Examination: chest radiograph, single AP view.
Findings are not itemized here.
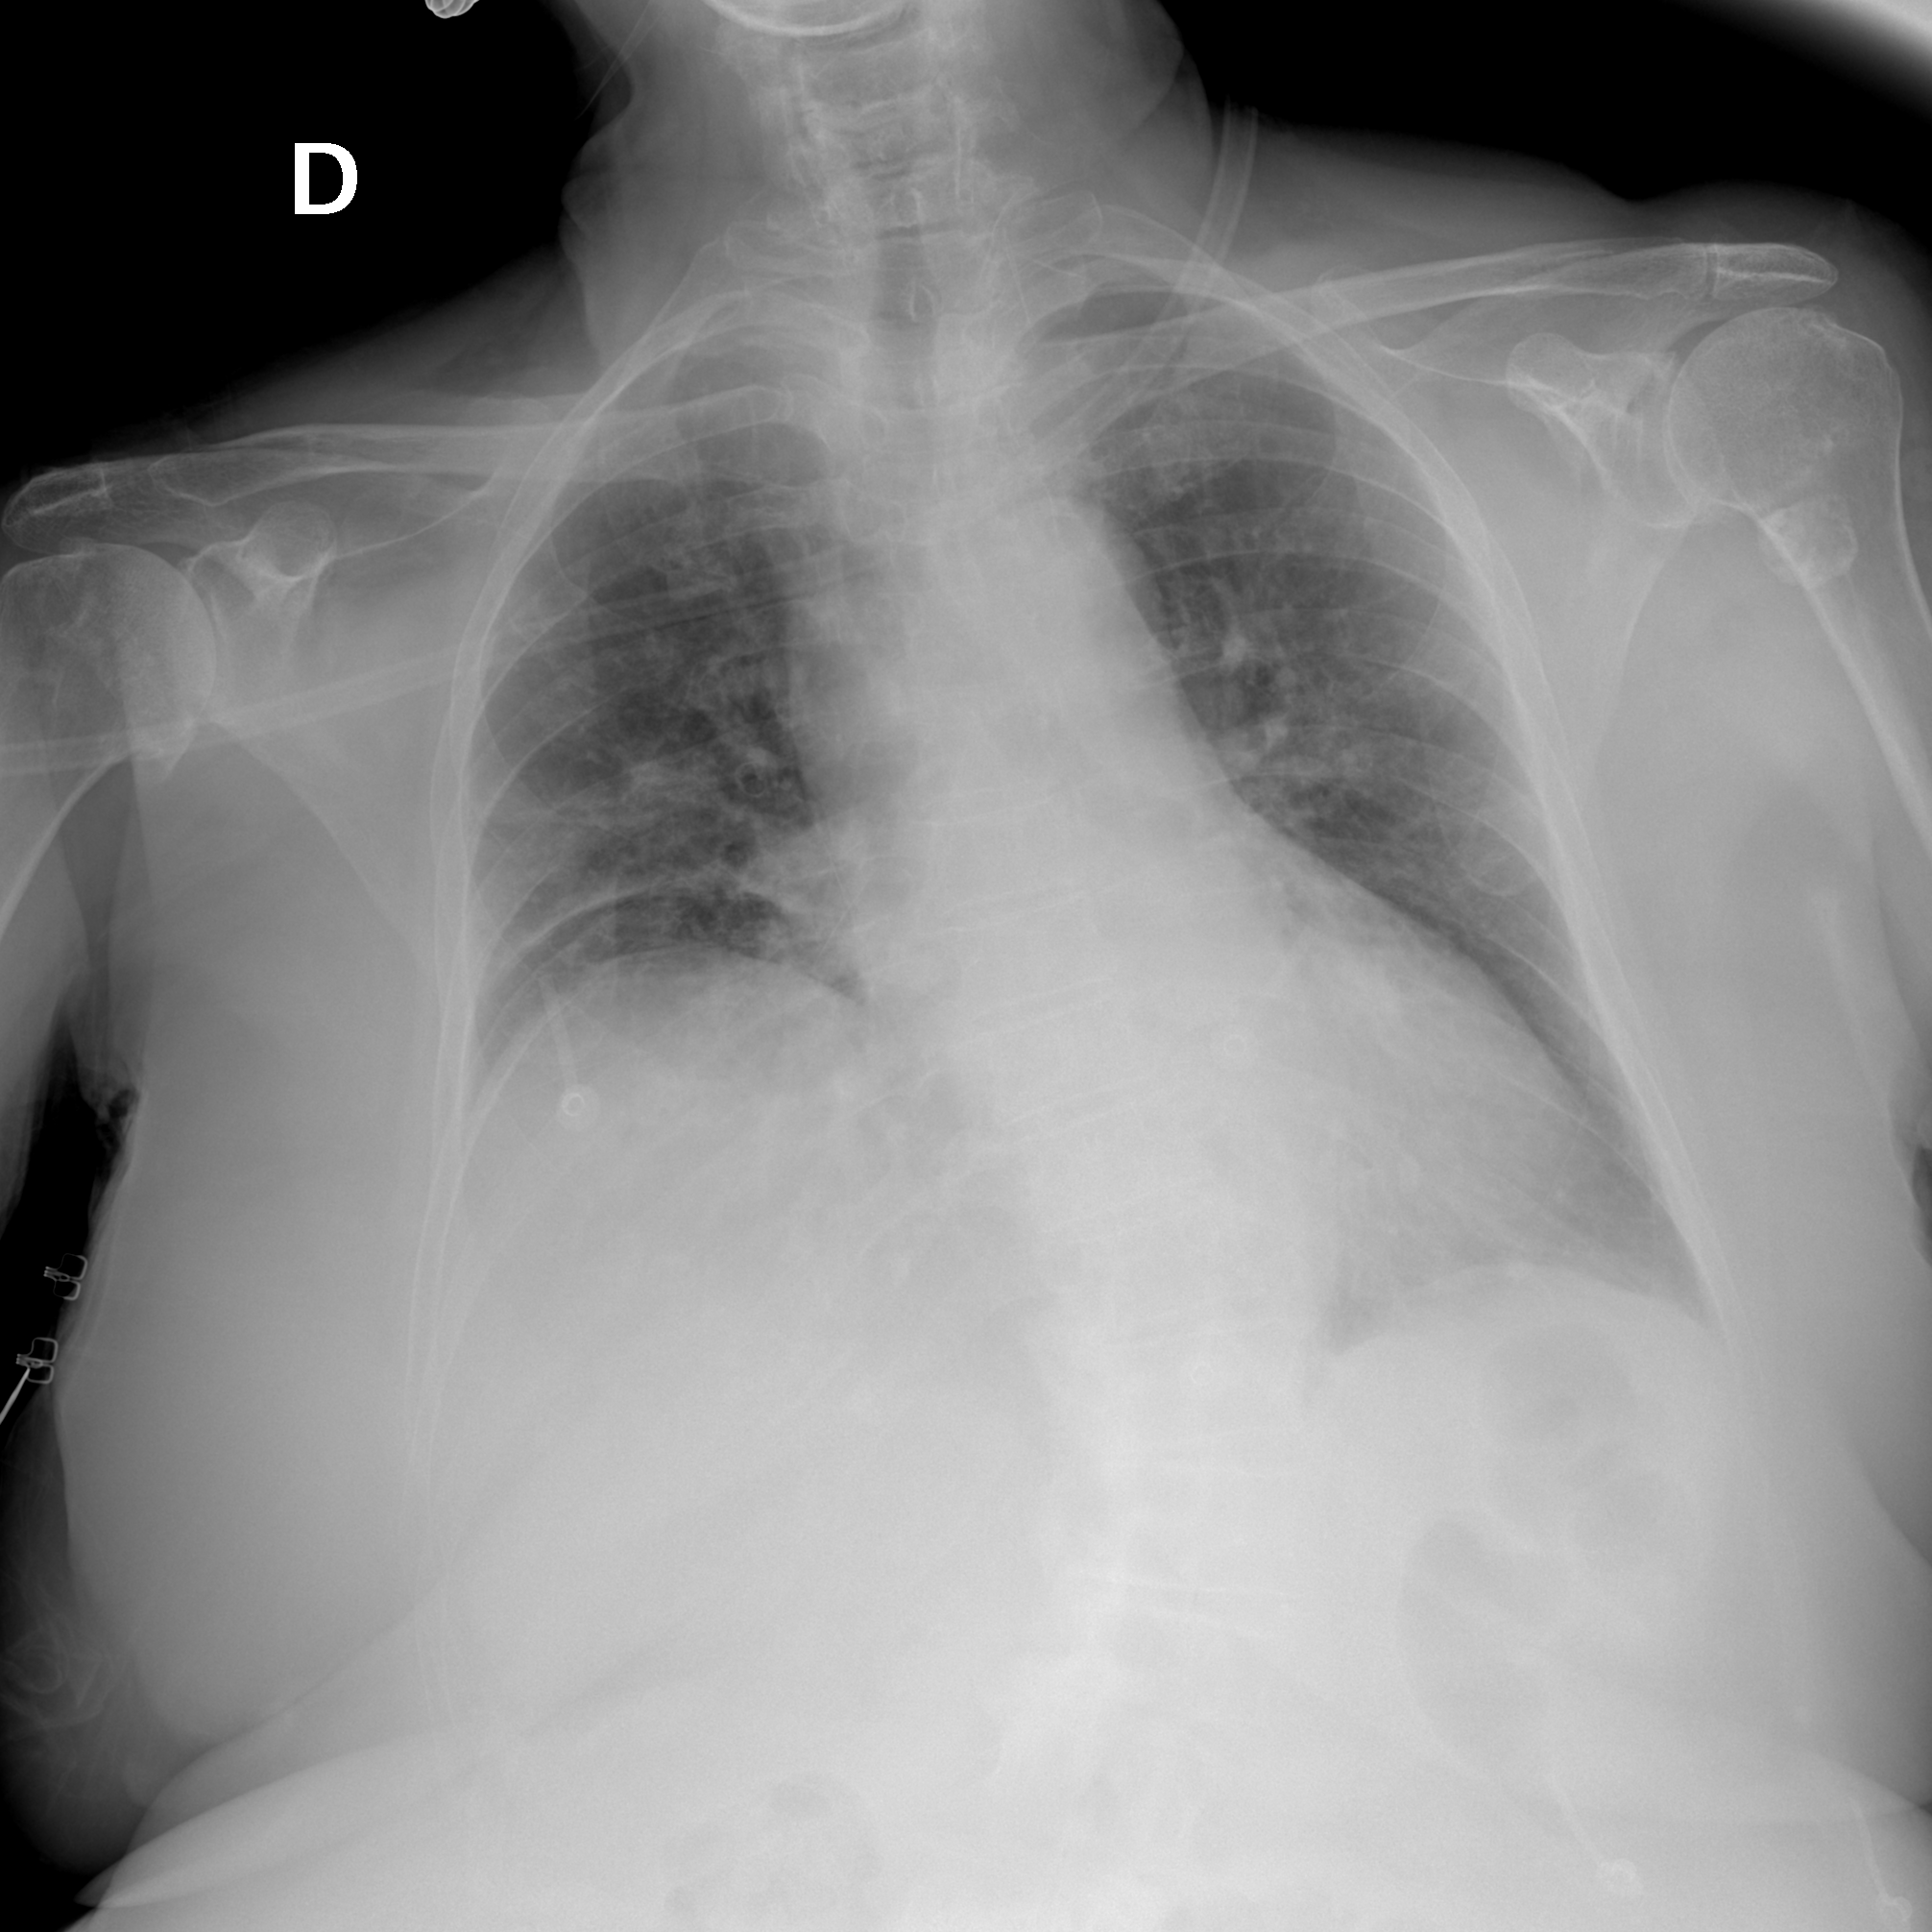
The patient's COVID-19 swab test came back positive.